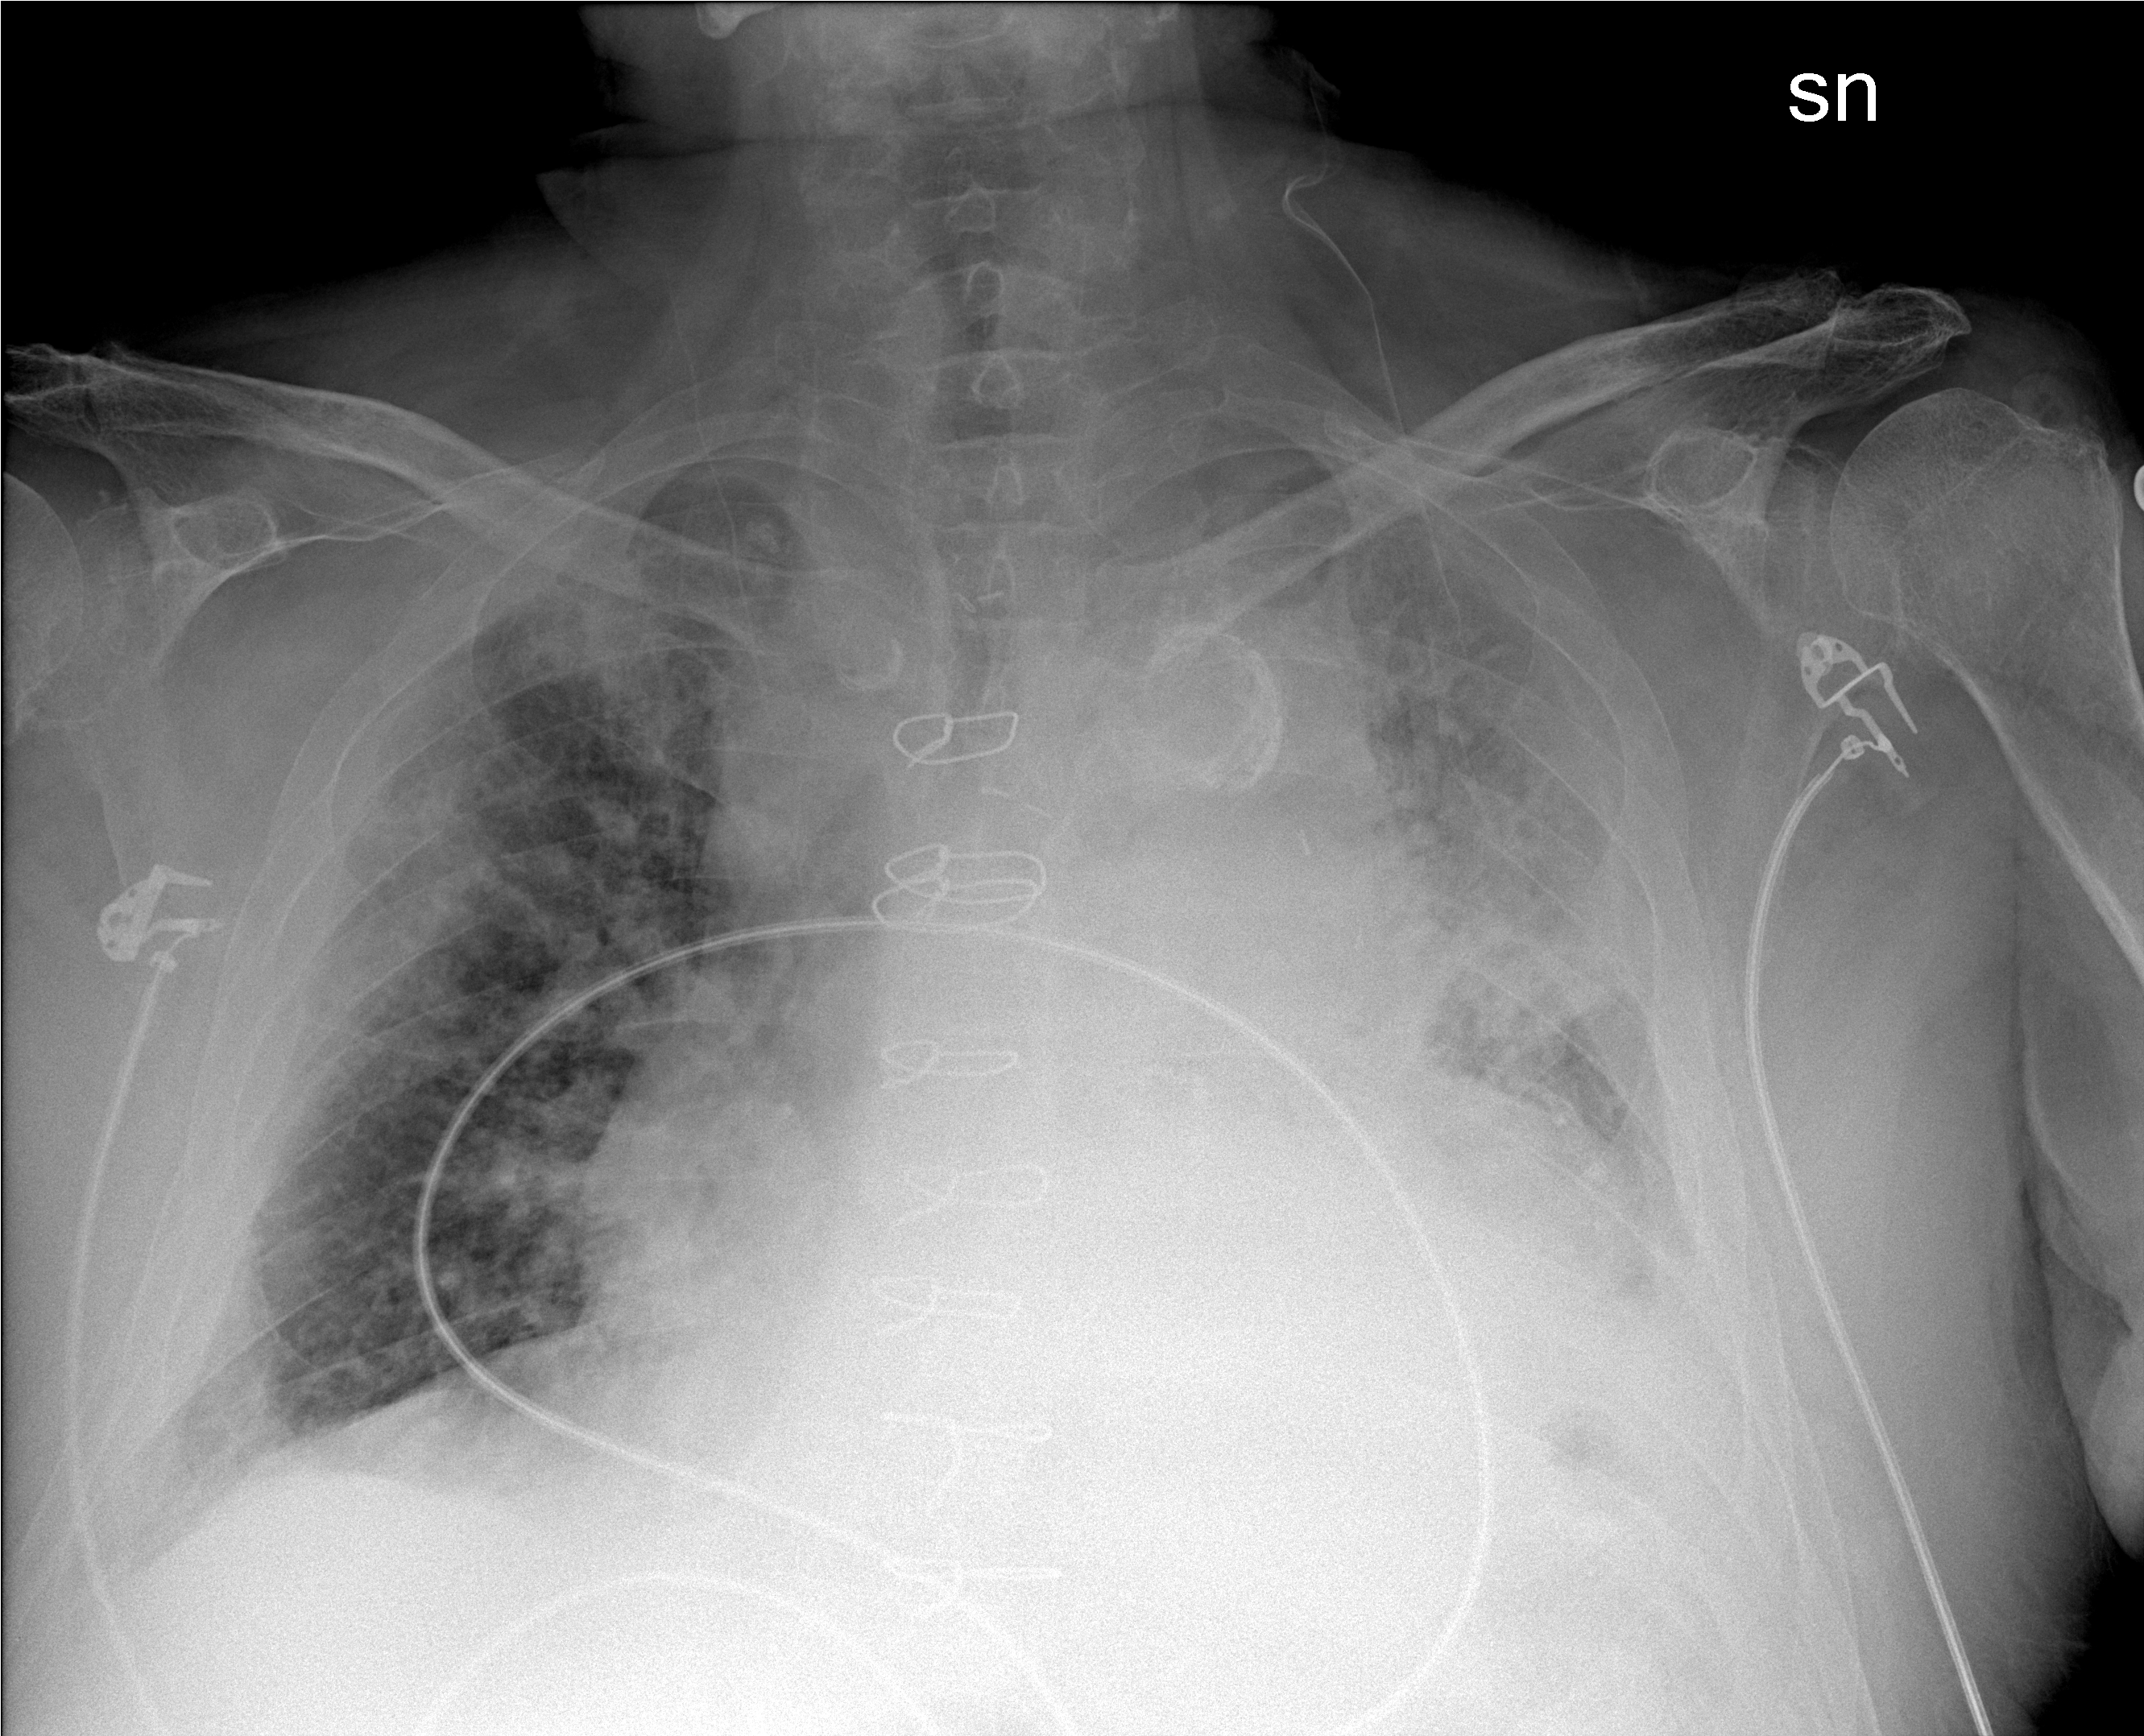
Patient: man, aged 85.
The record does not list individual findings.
Chest radiograph, anteroposterior (AP) view.
The nasopharyngeal swab was positive for SARS-CoV-2.
On radiologist review, at least one radiological finding was present.